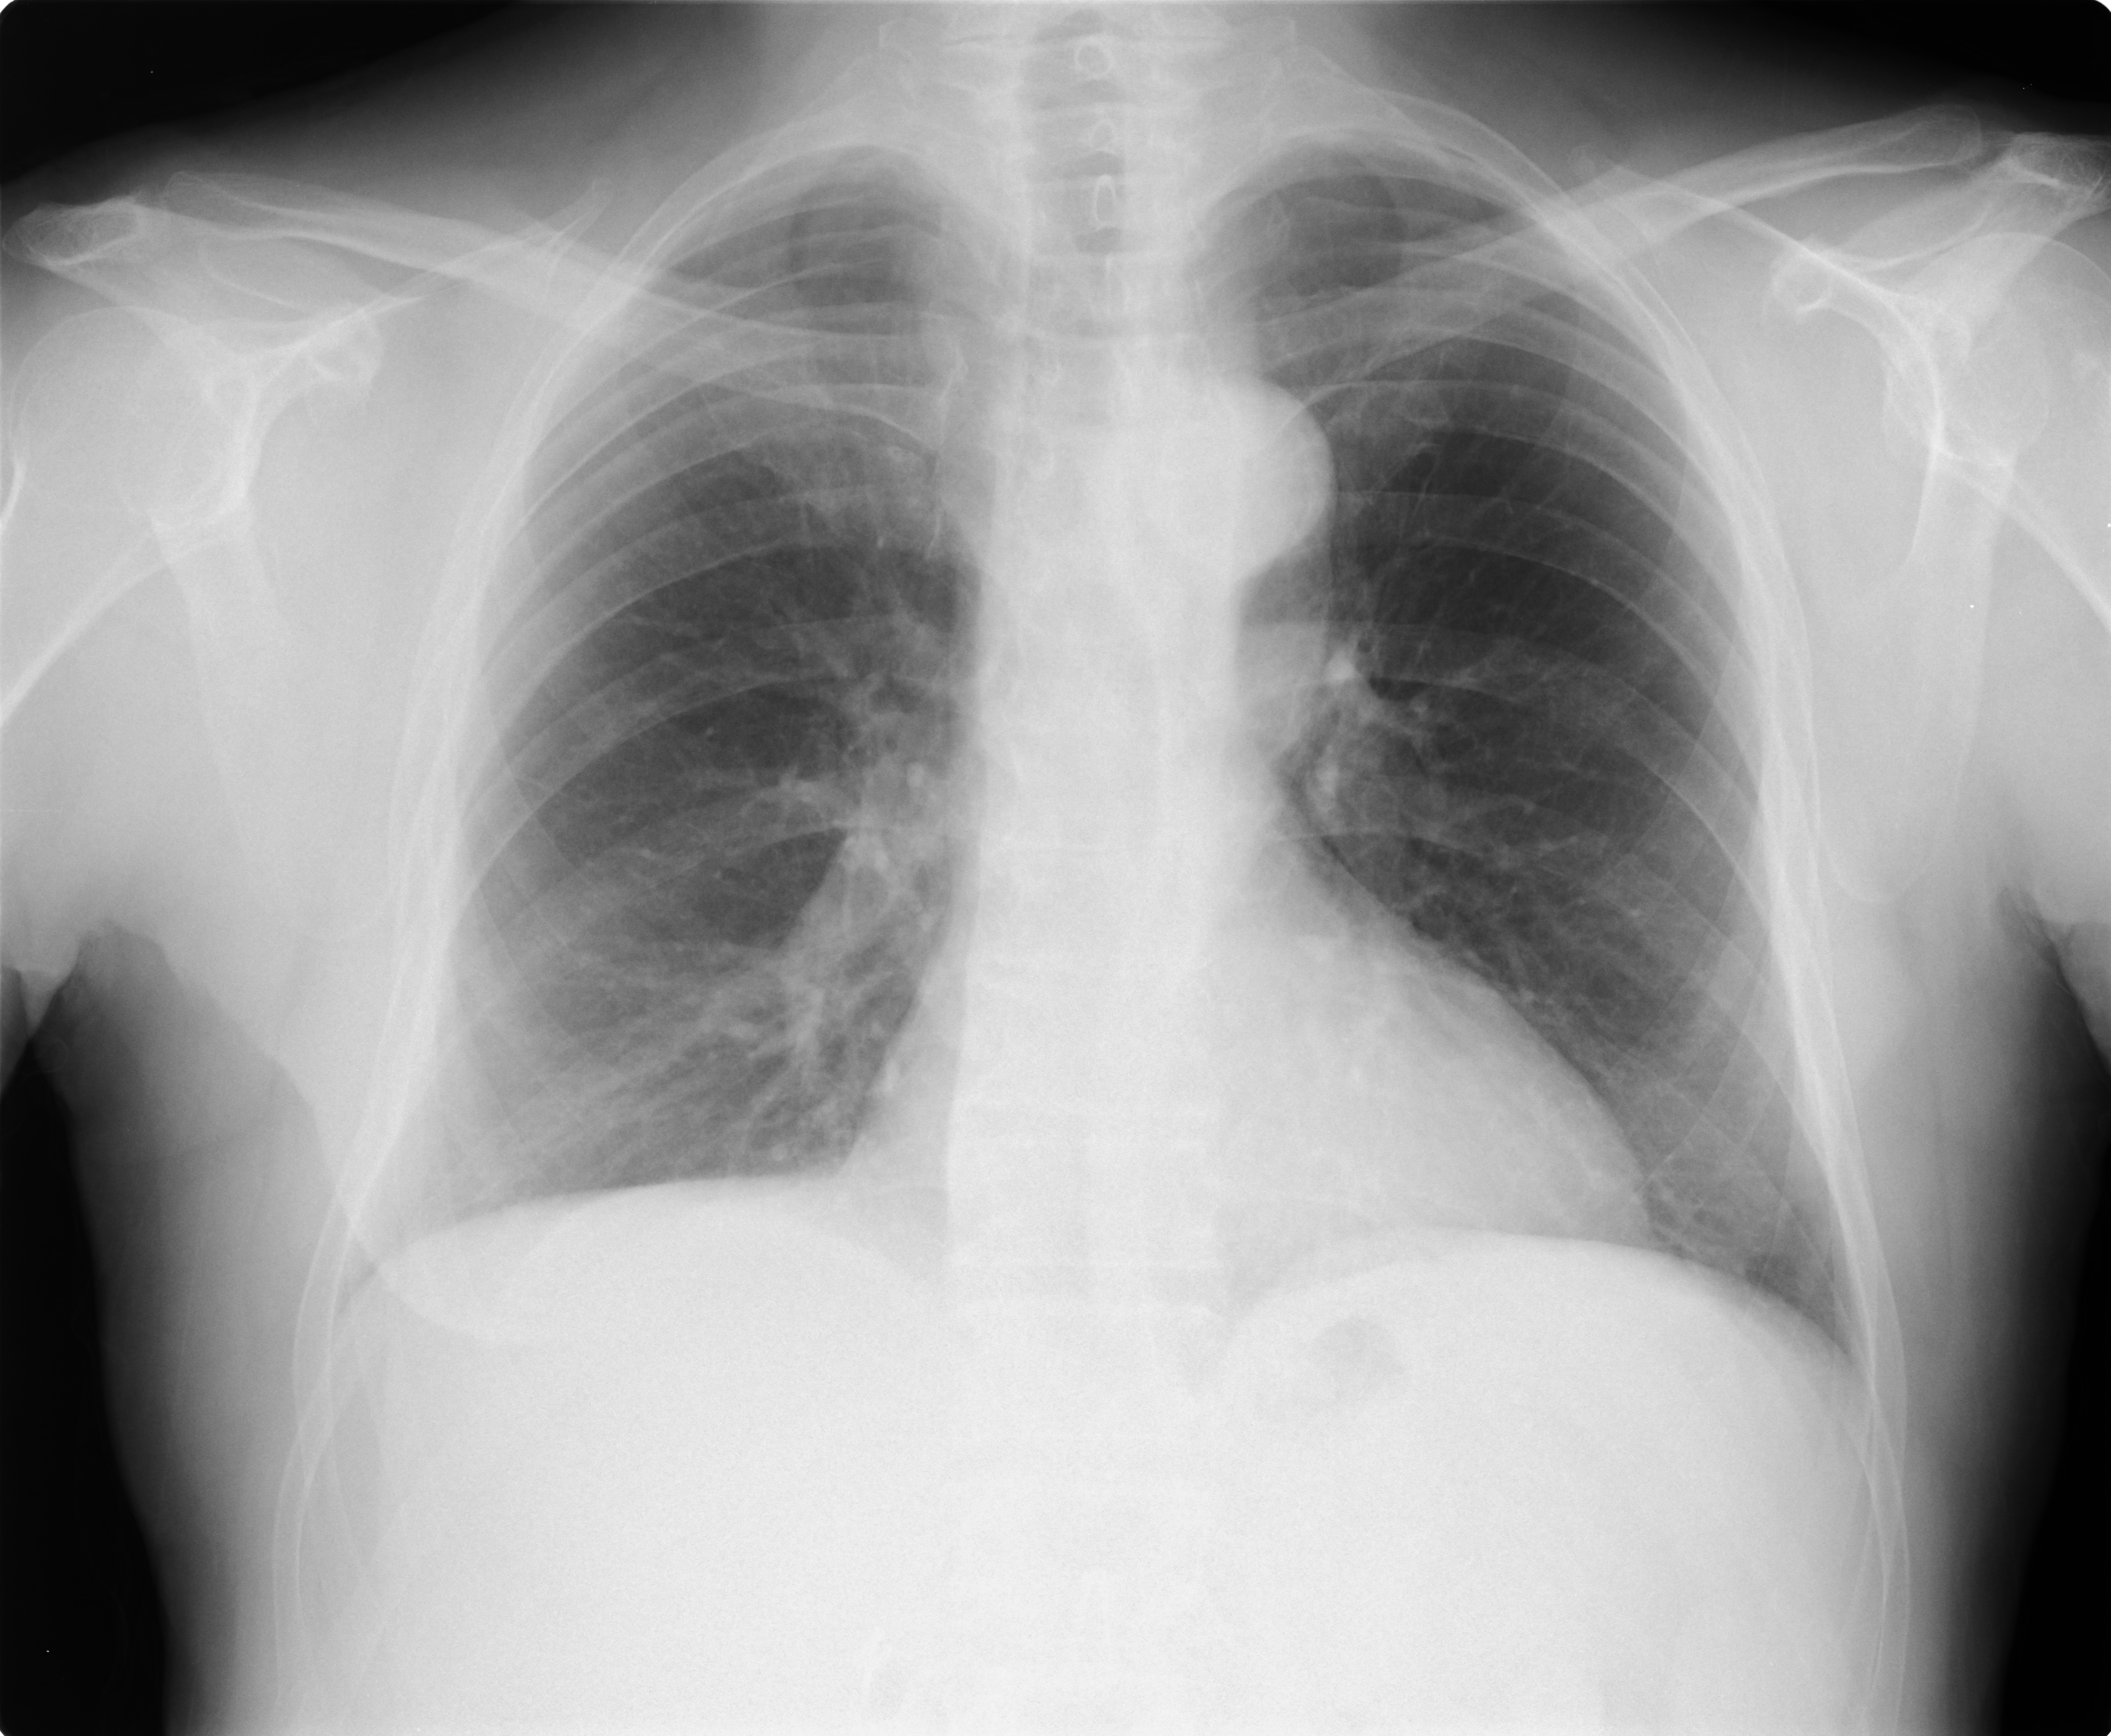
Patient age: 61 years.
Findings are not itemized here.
Examination: CXR
Sex: male
COVID-19 swab: positive (virus detected)
Radiologist review: no apparent lung abnormality